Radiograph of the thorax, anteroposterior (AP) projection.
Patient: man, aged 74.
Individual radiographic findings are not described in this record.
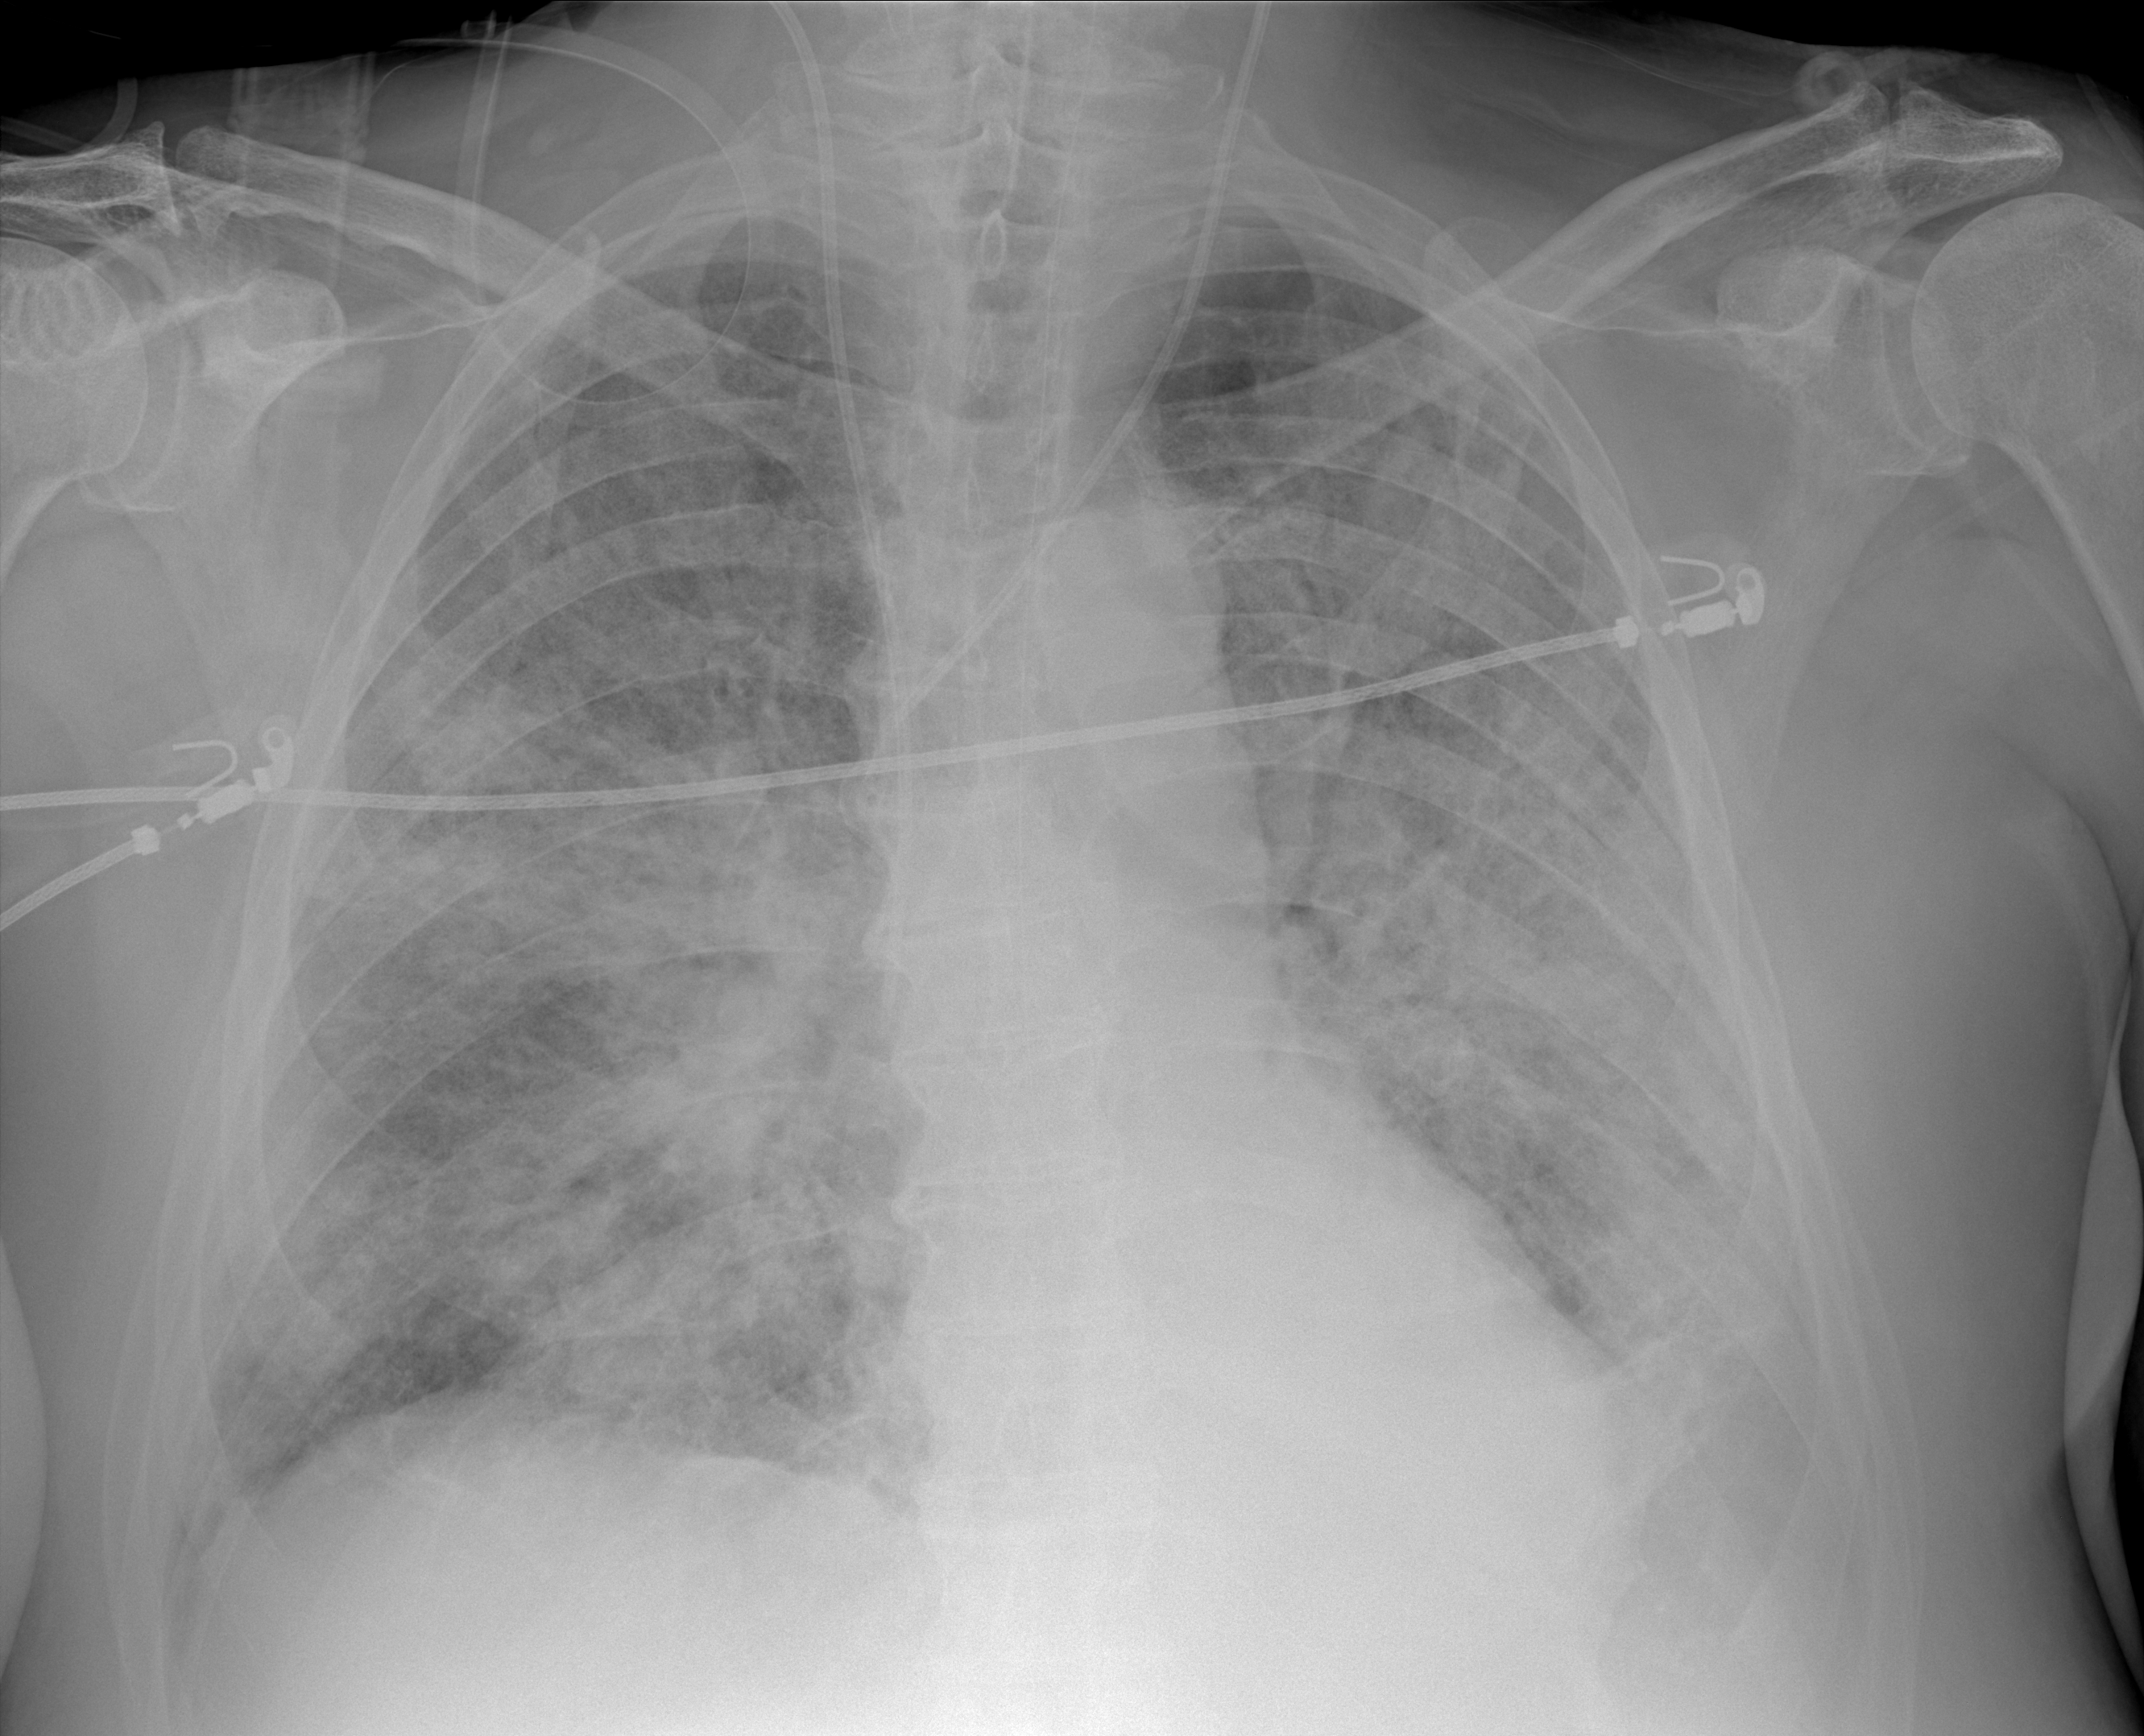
The nasopharyngeal swab was positive for SARS-CoV-2.
Radiologists classed the examination as showing a radiological finding.